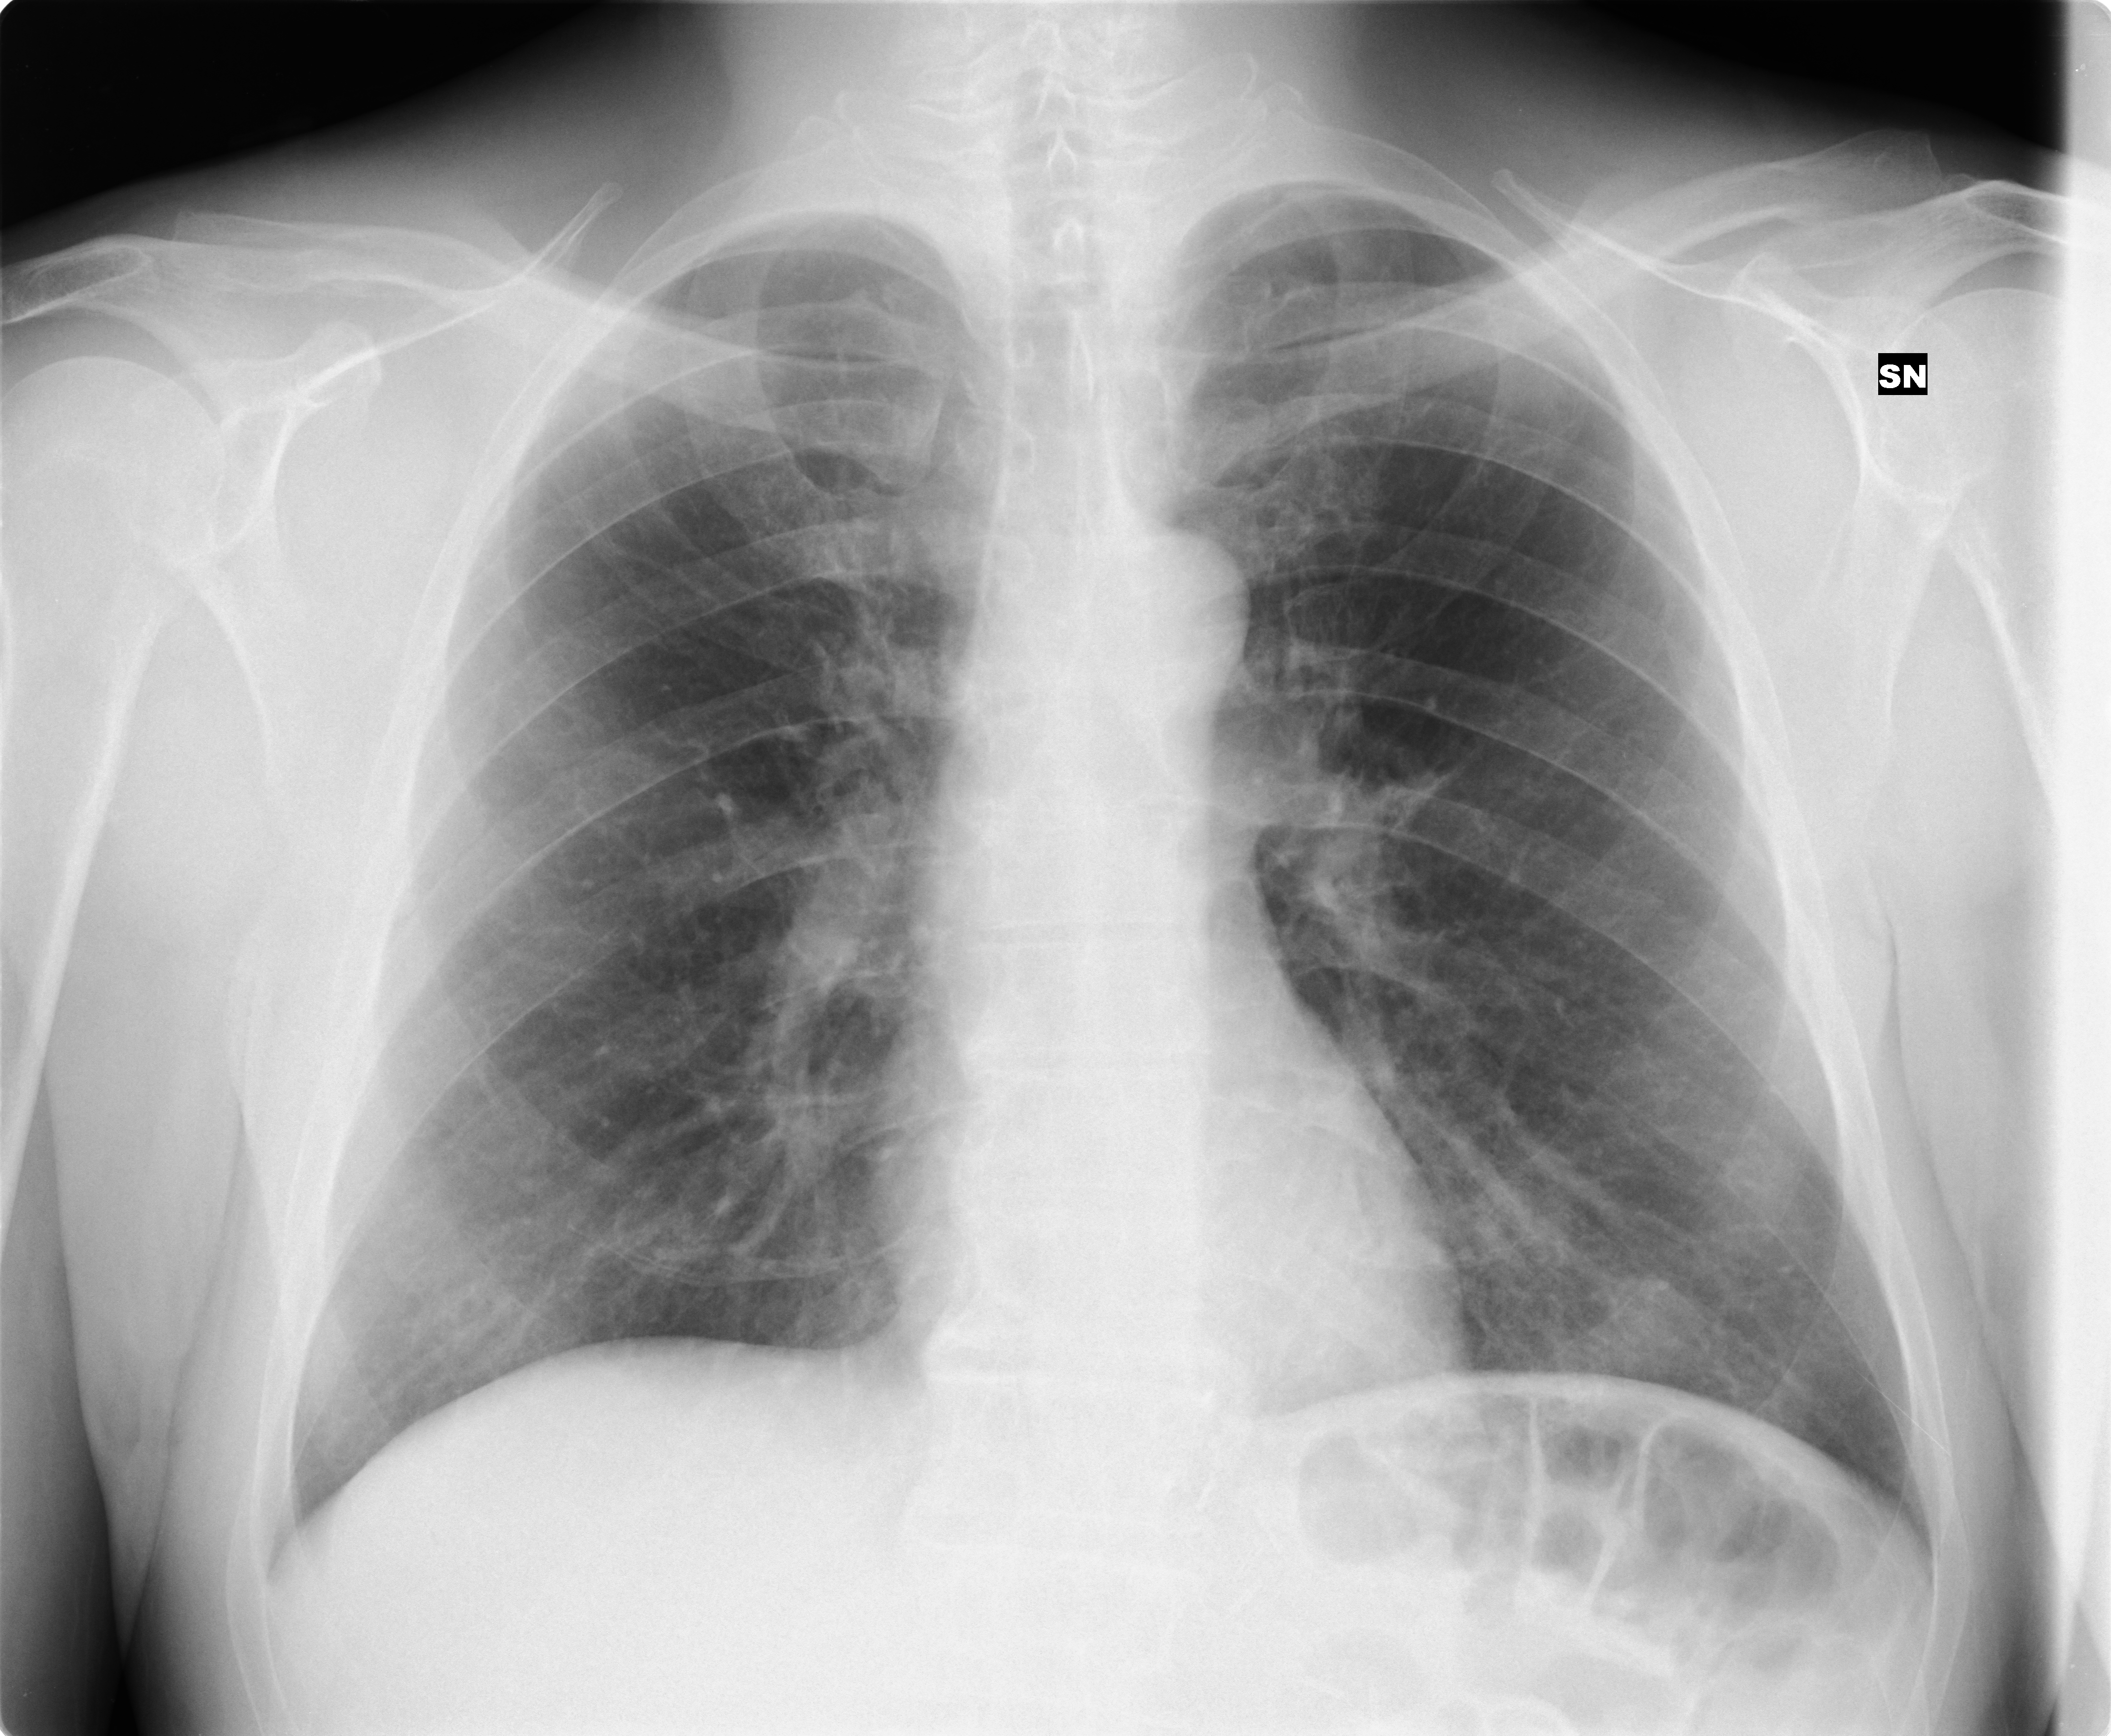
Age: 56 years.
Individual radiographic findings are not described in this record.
Radiograph of the thorax.
The patient's COVID-19 swab test came back positive.
Review by radiologists found no apparent lung pathology.